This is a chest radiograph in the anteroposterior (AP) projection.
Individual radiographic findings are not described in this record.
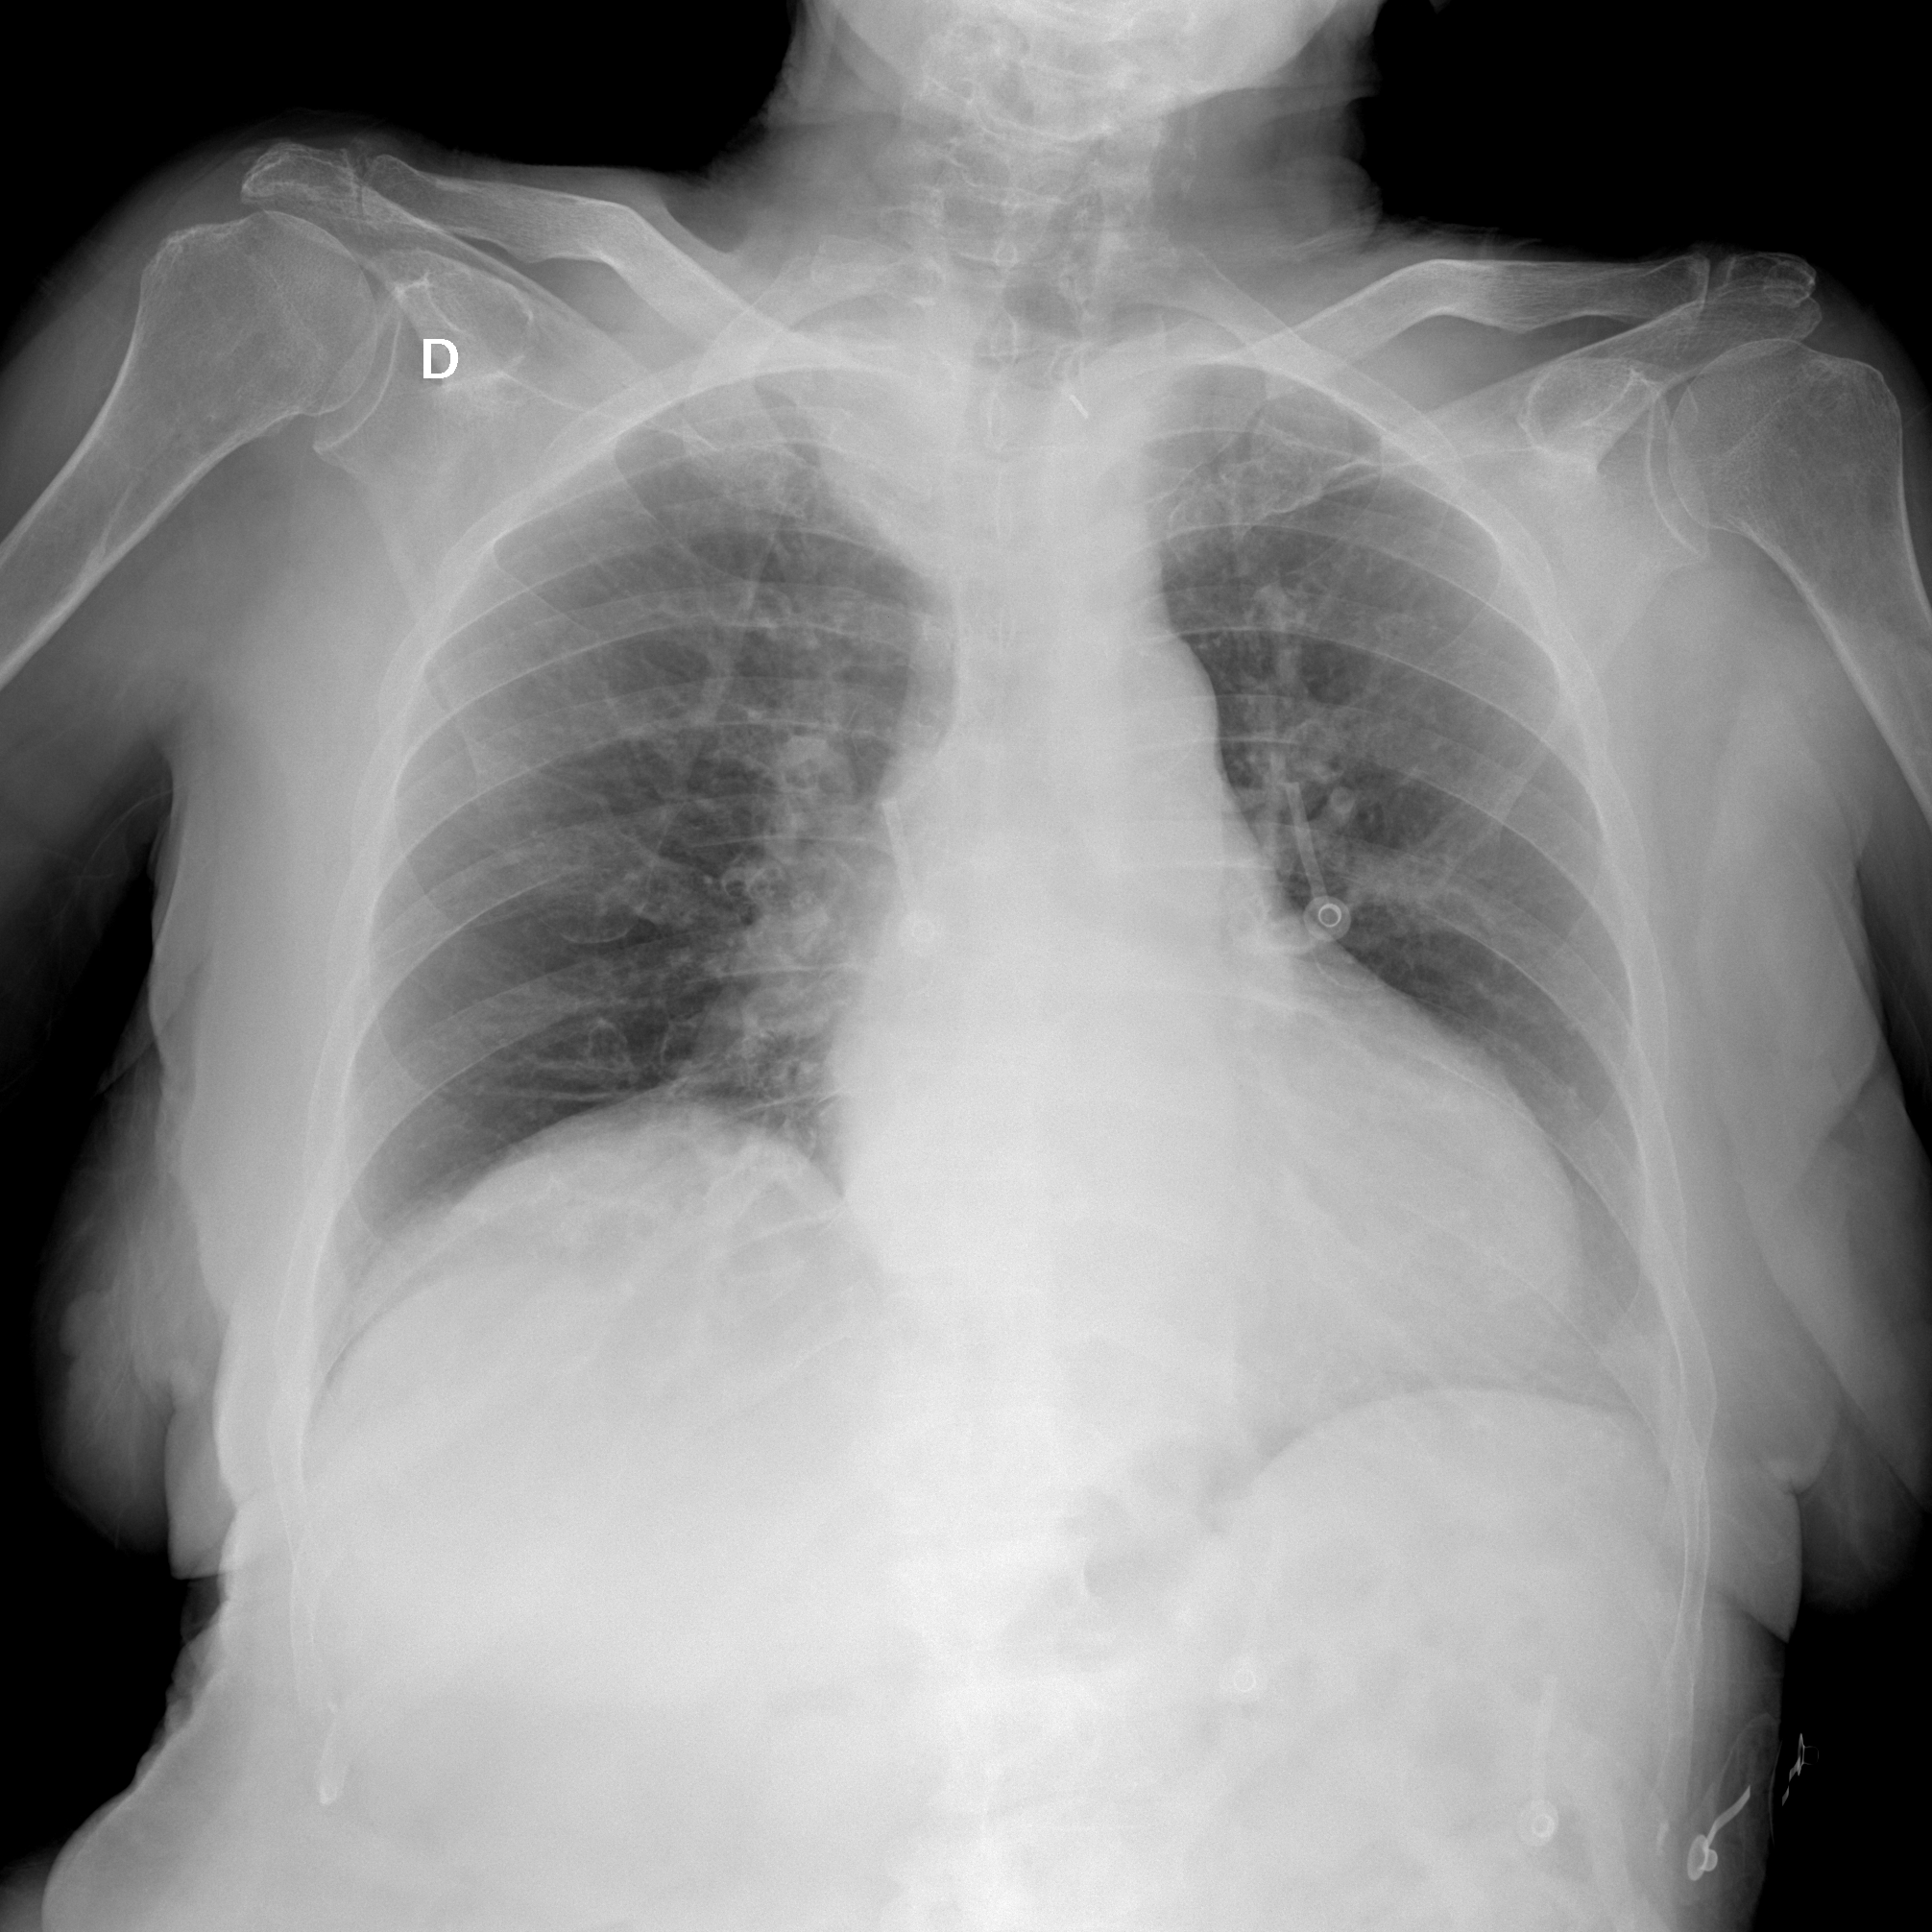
Laboratory testing of a nasopharyngeal swab was negative for SARS-CoV-2.
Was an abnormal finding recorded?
No. The examination was labelled as showing no apparent lung abnormality.